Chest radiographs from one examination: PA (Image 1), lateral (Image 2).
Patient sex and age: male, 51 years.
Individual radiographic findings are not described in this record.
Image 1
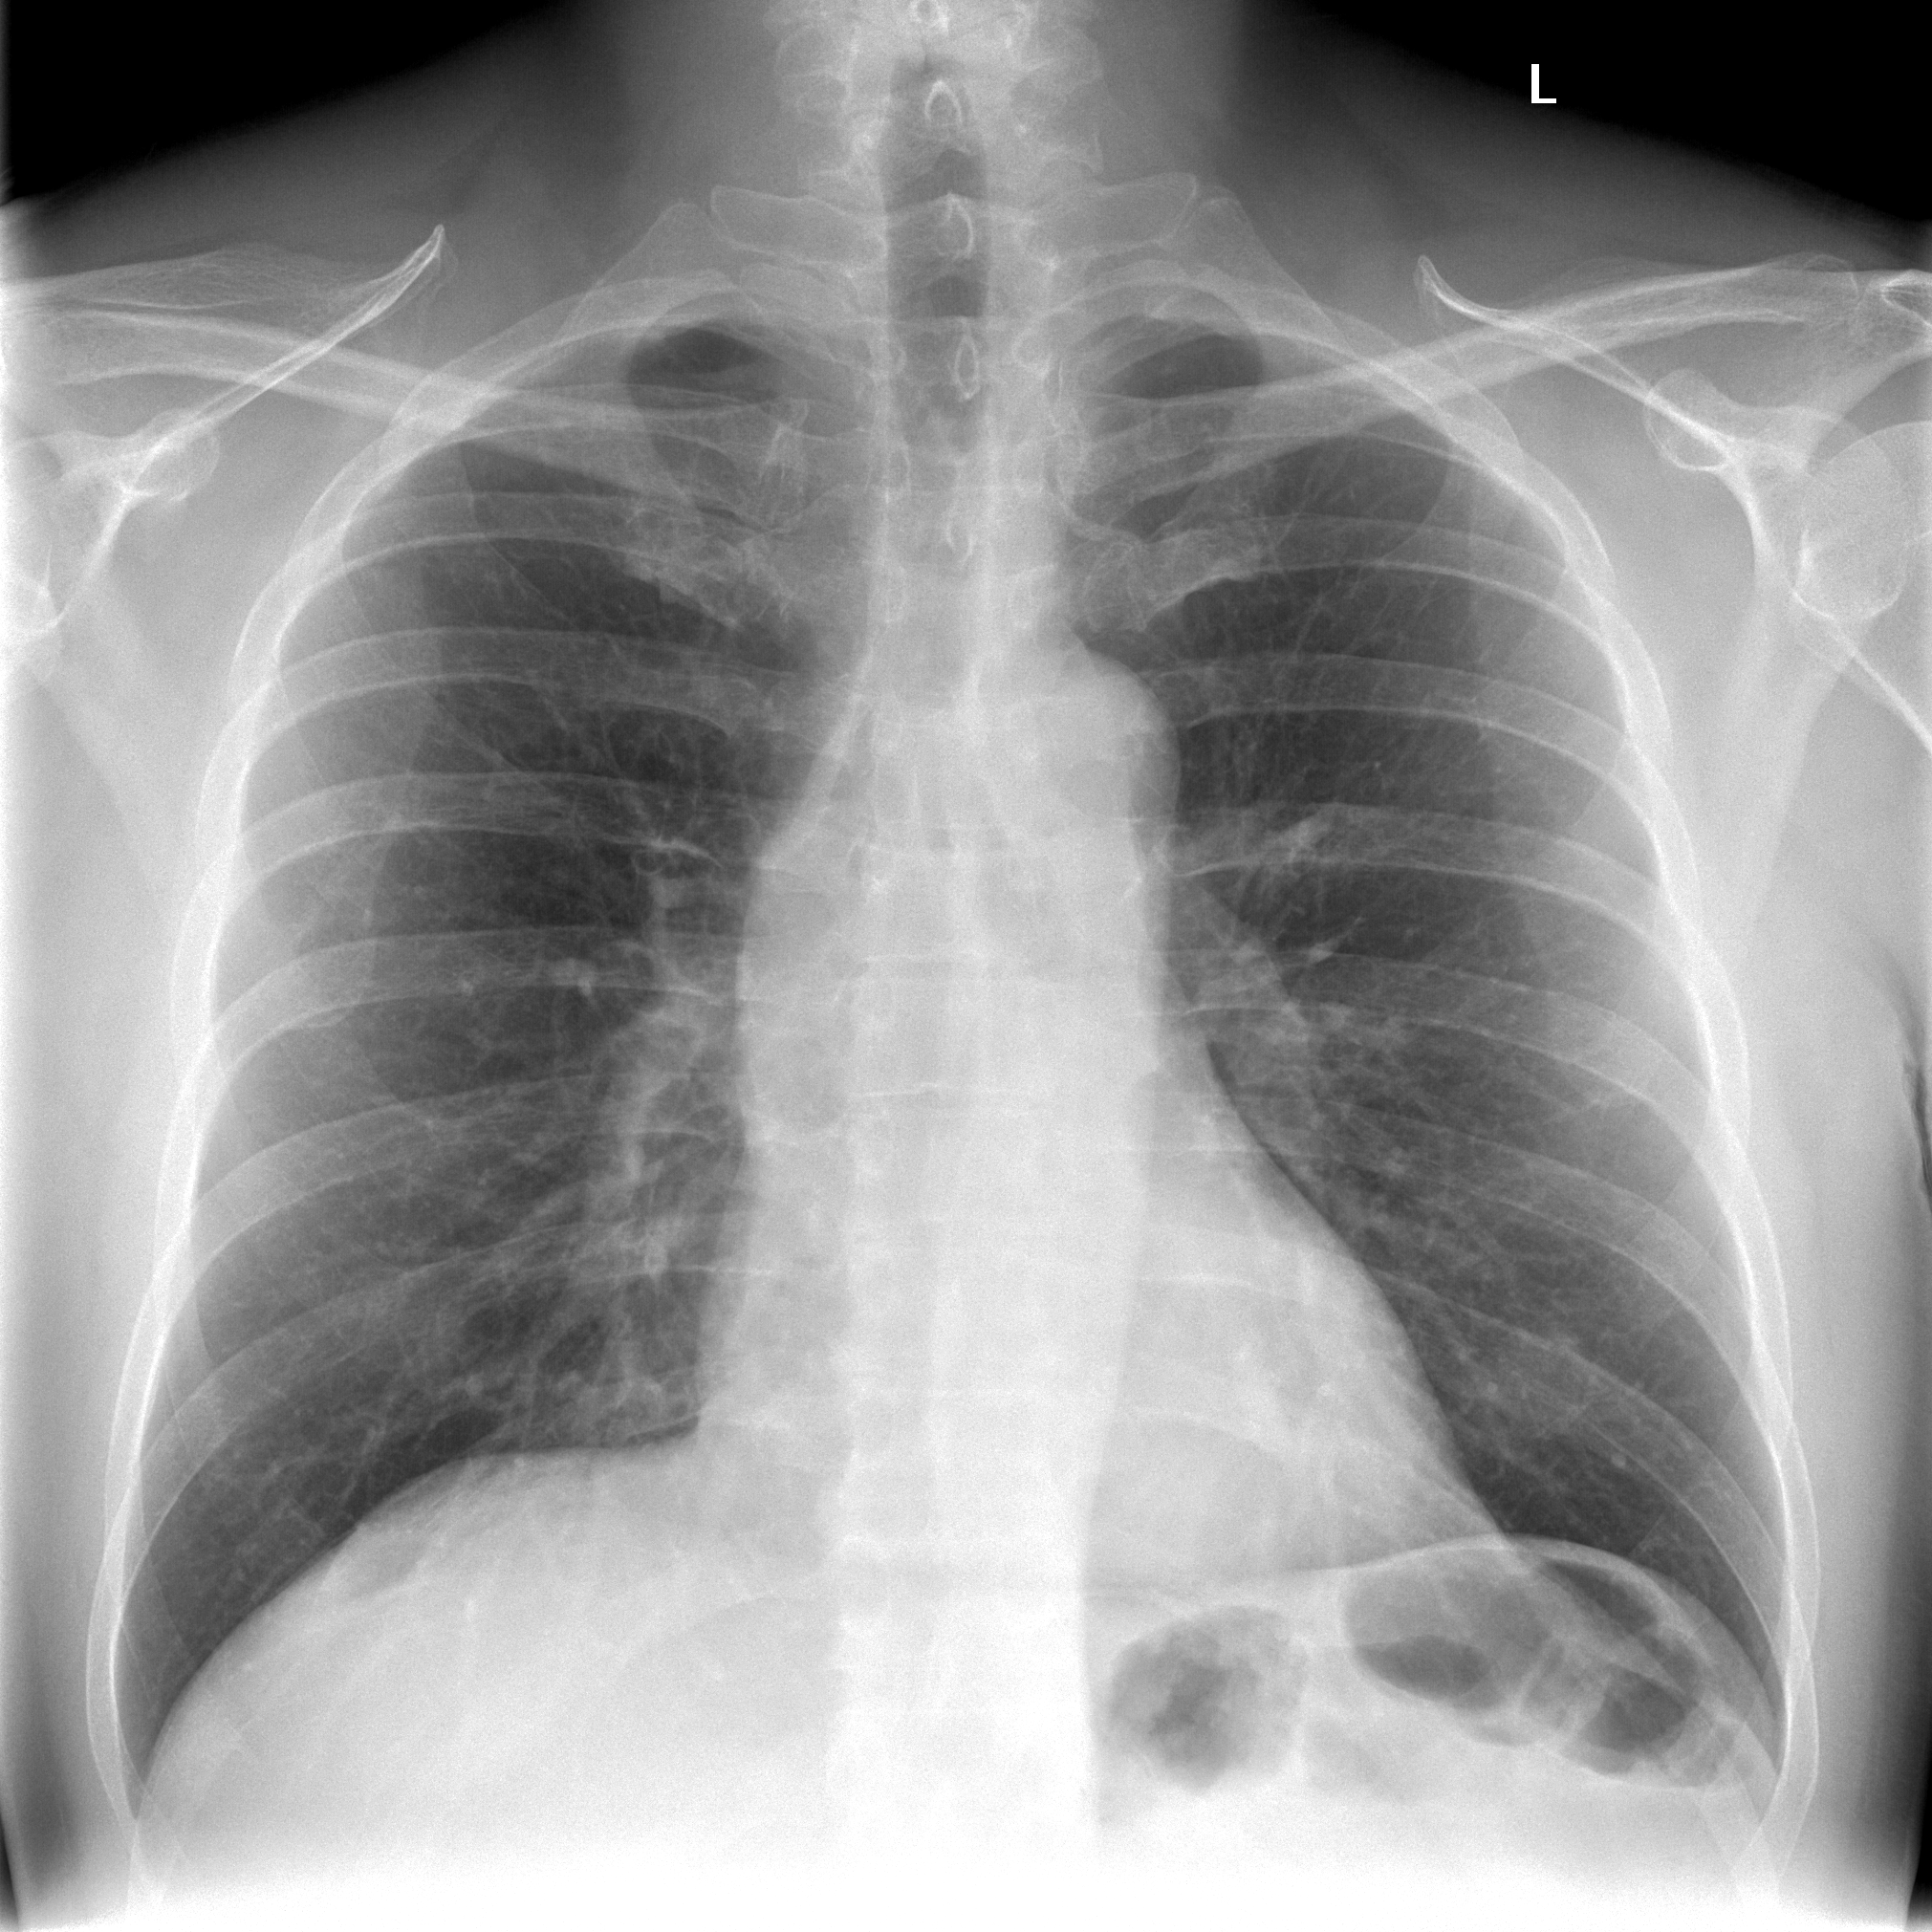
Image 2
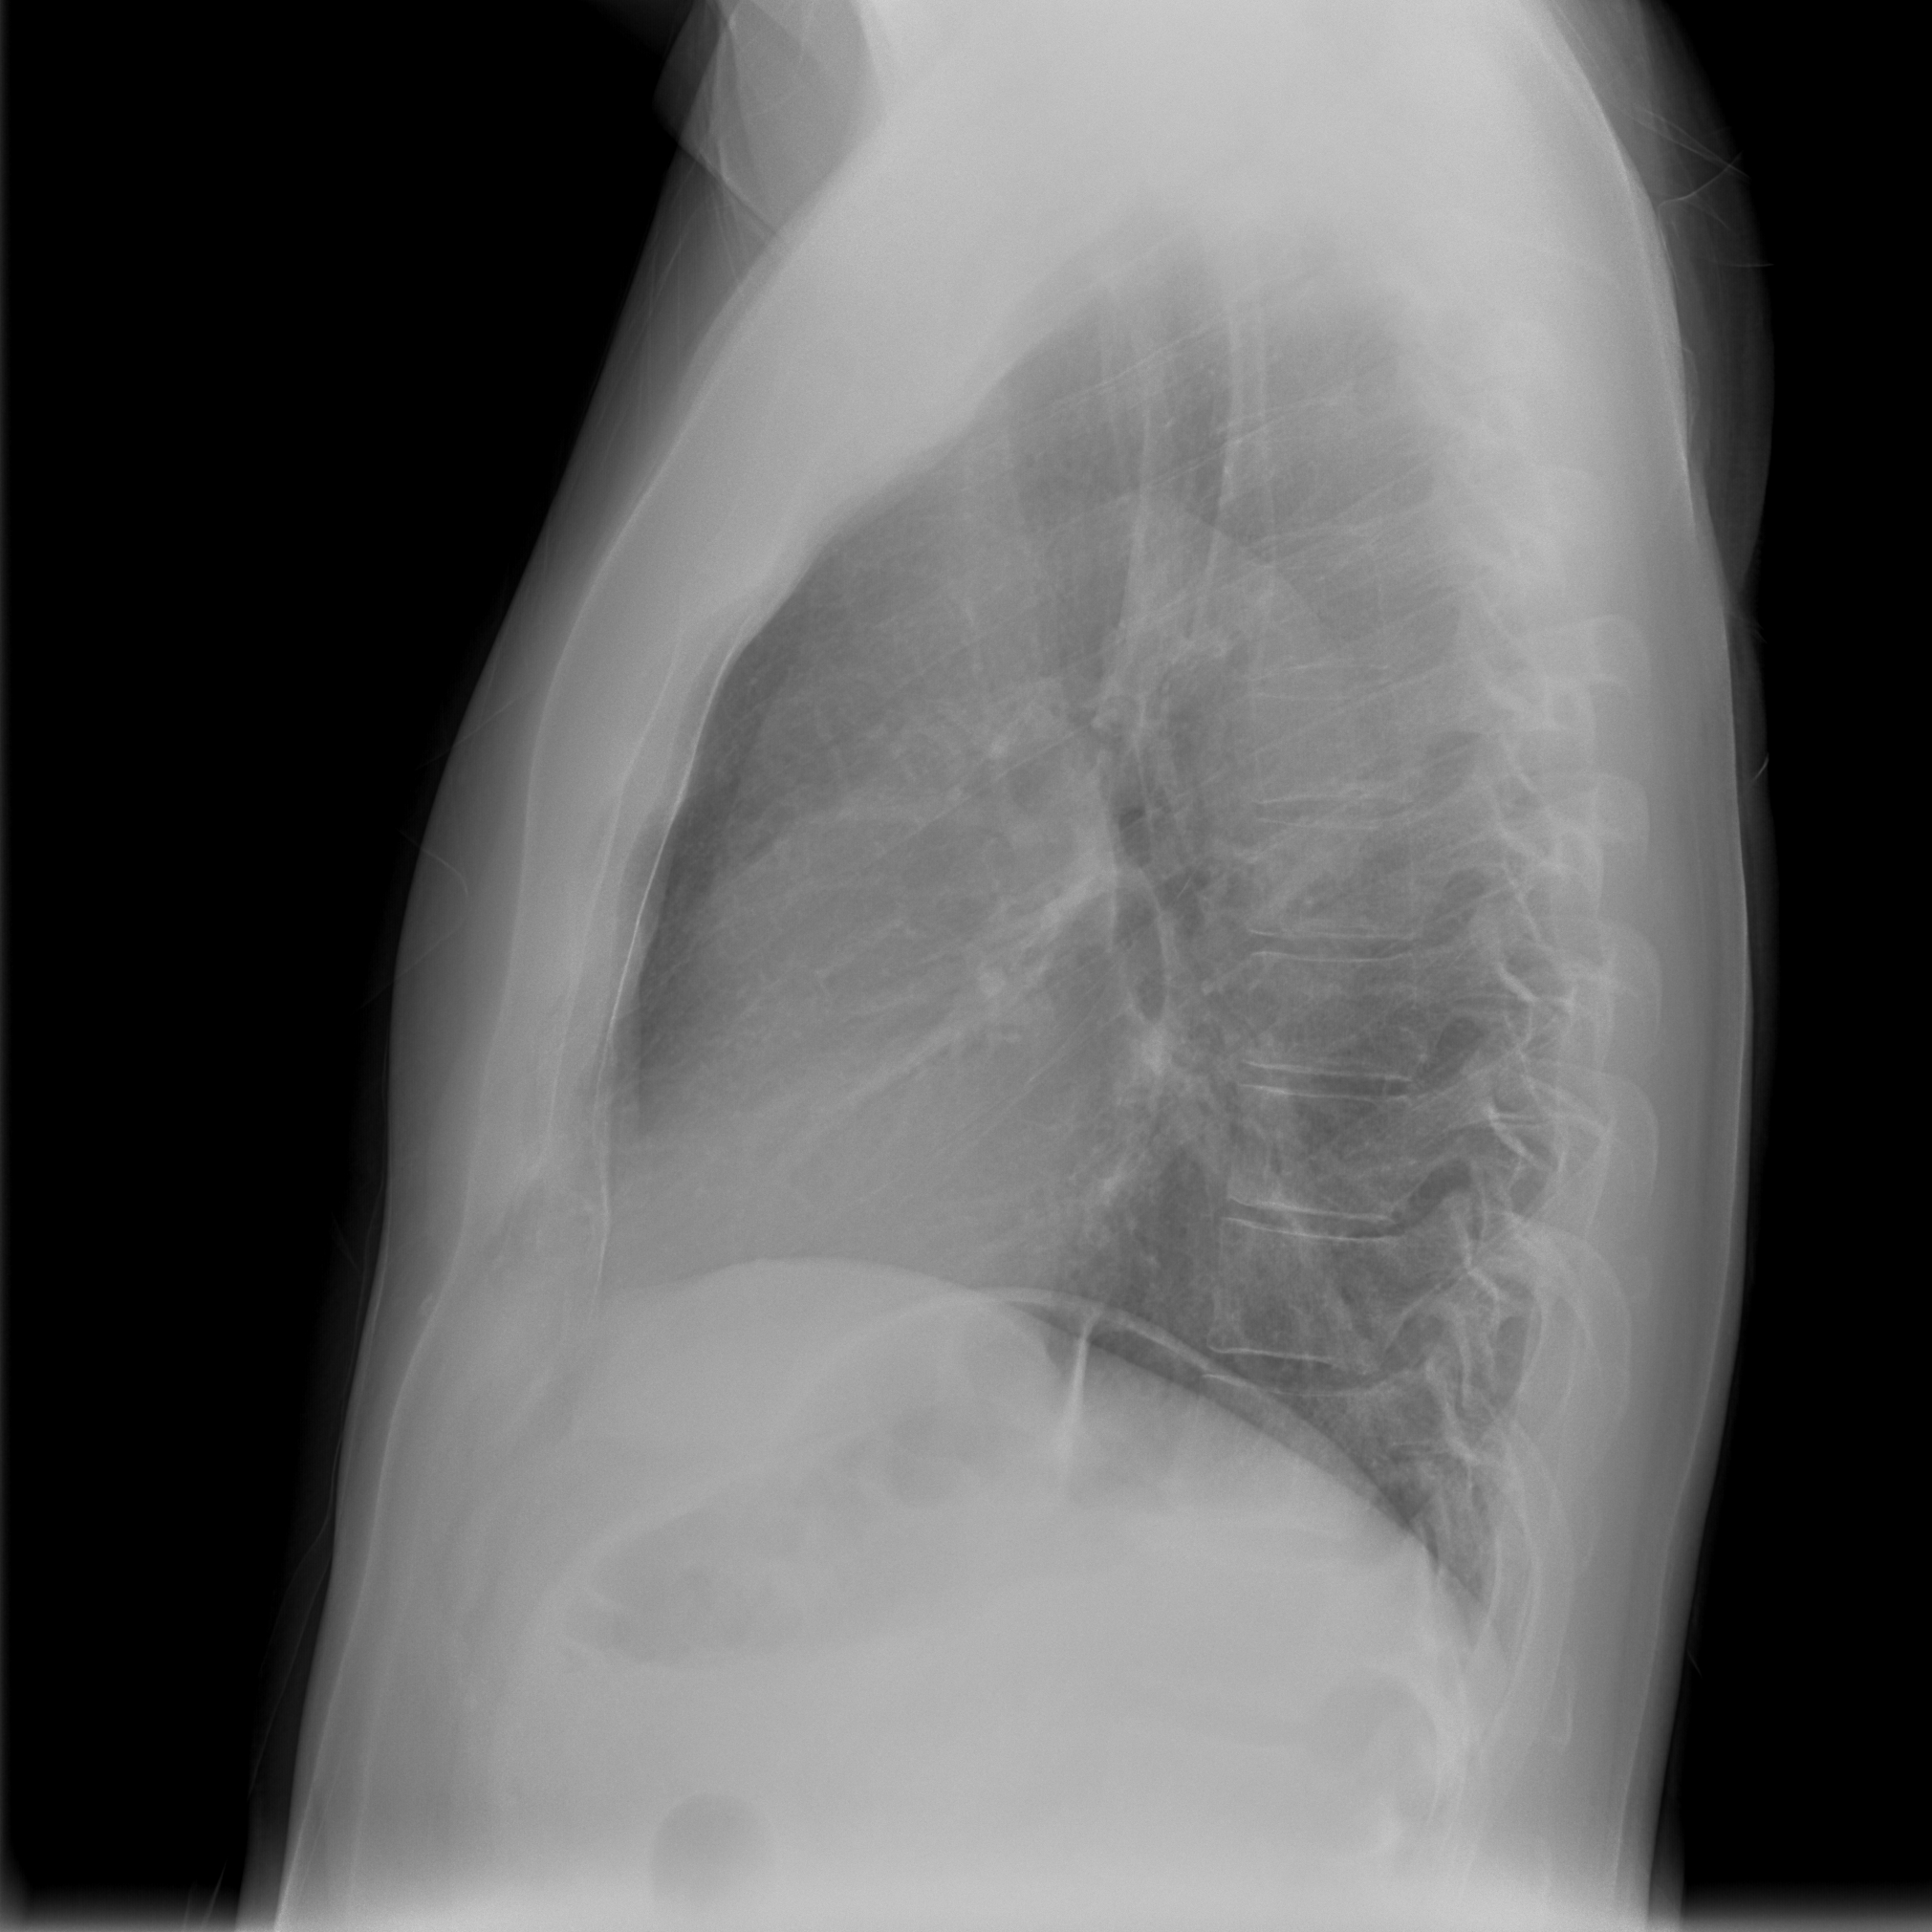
The patient's COVID-19 swab test came back positive.
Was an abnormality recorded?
No. According to the record, there is no apparent lung pathology.